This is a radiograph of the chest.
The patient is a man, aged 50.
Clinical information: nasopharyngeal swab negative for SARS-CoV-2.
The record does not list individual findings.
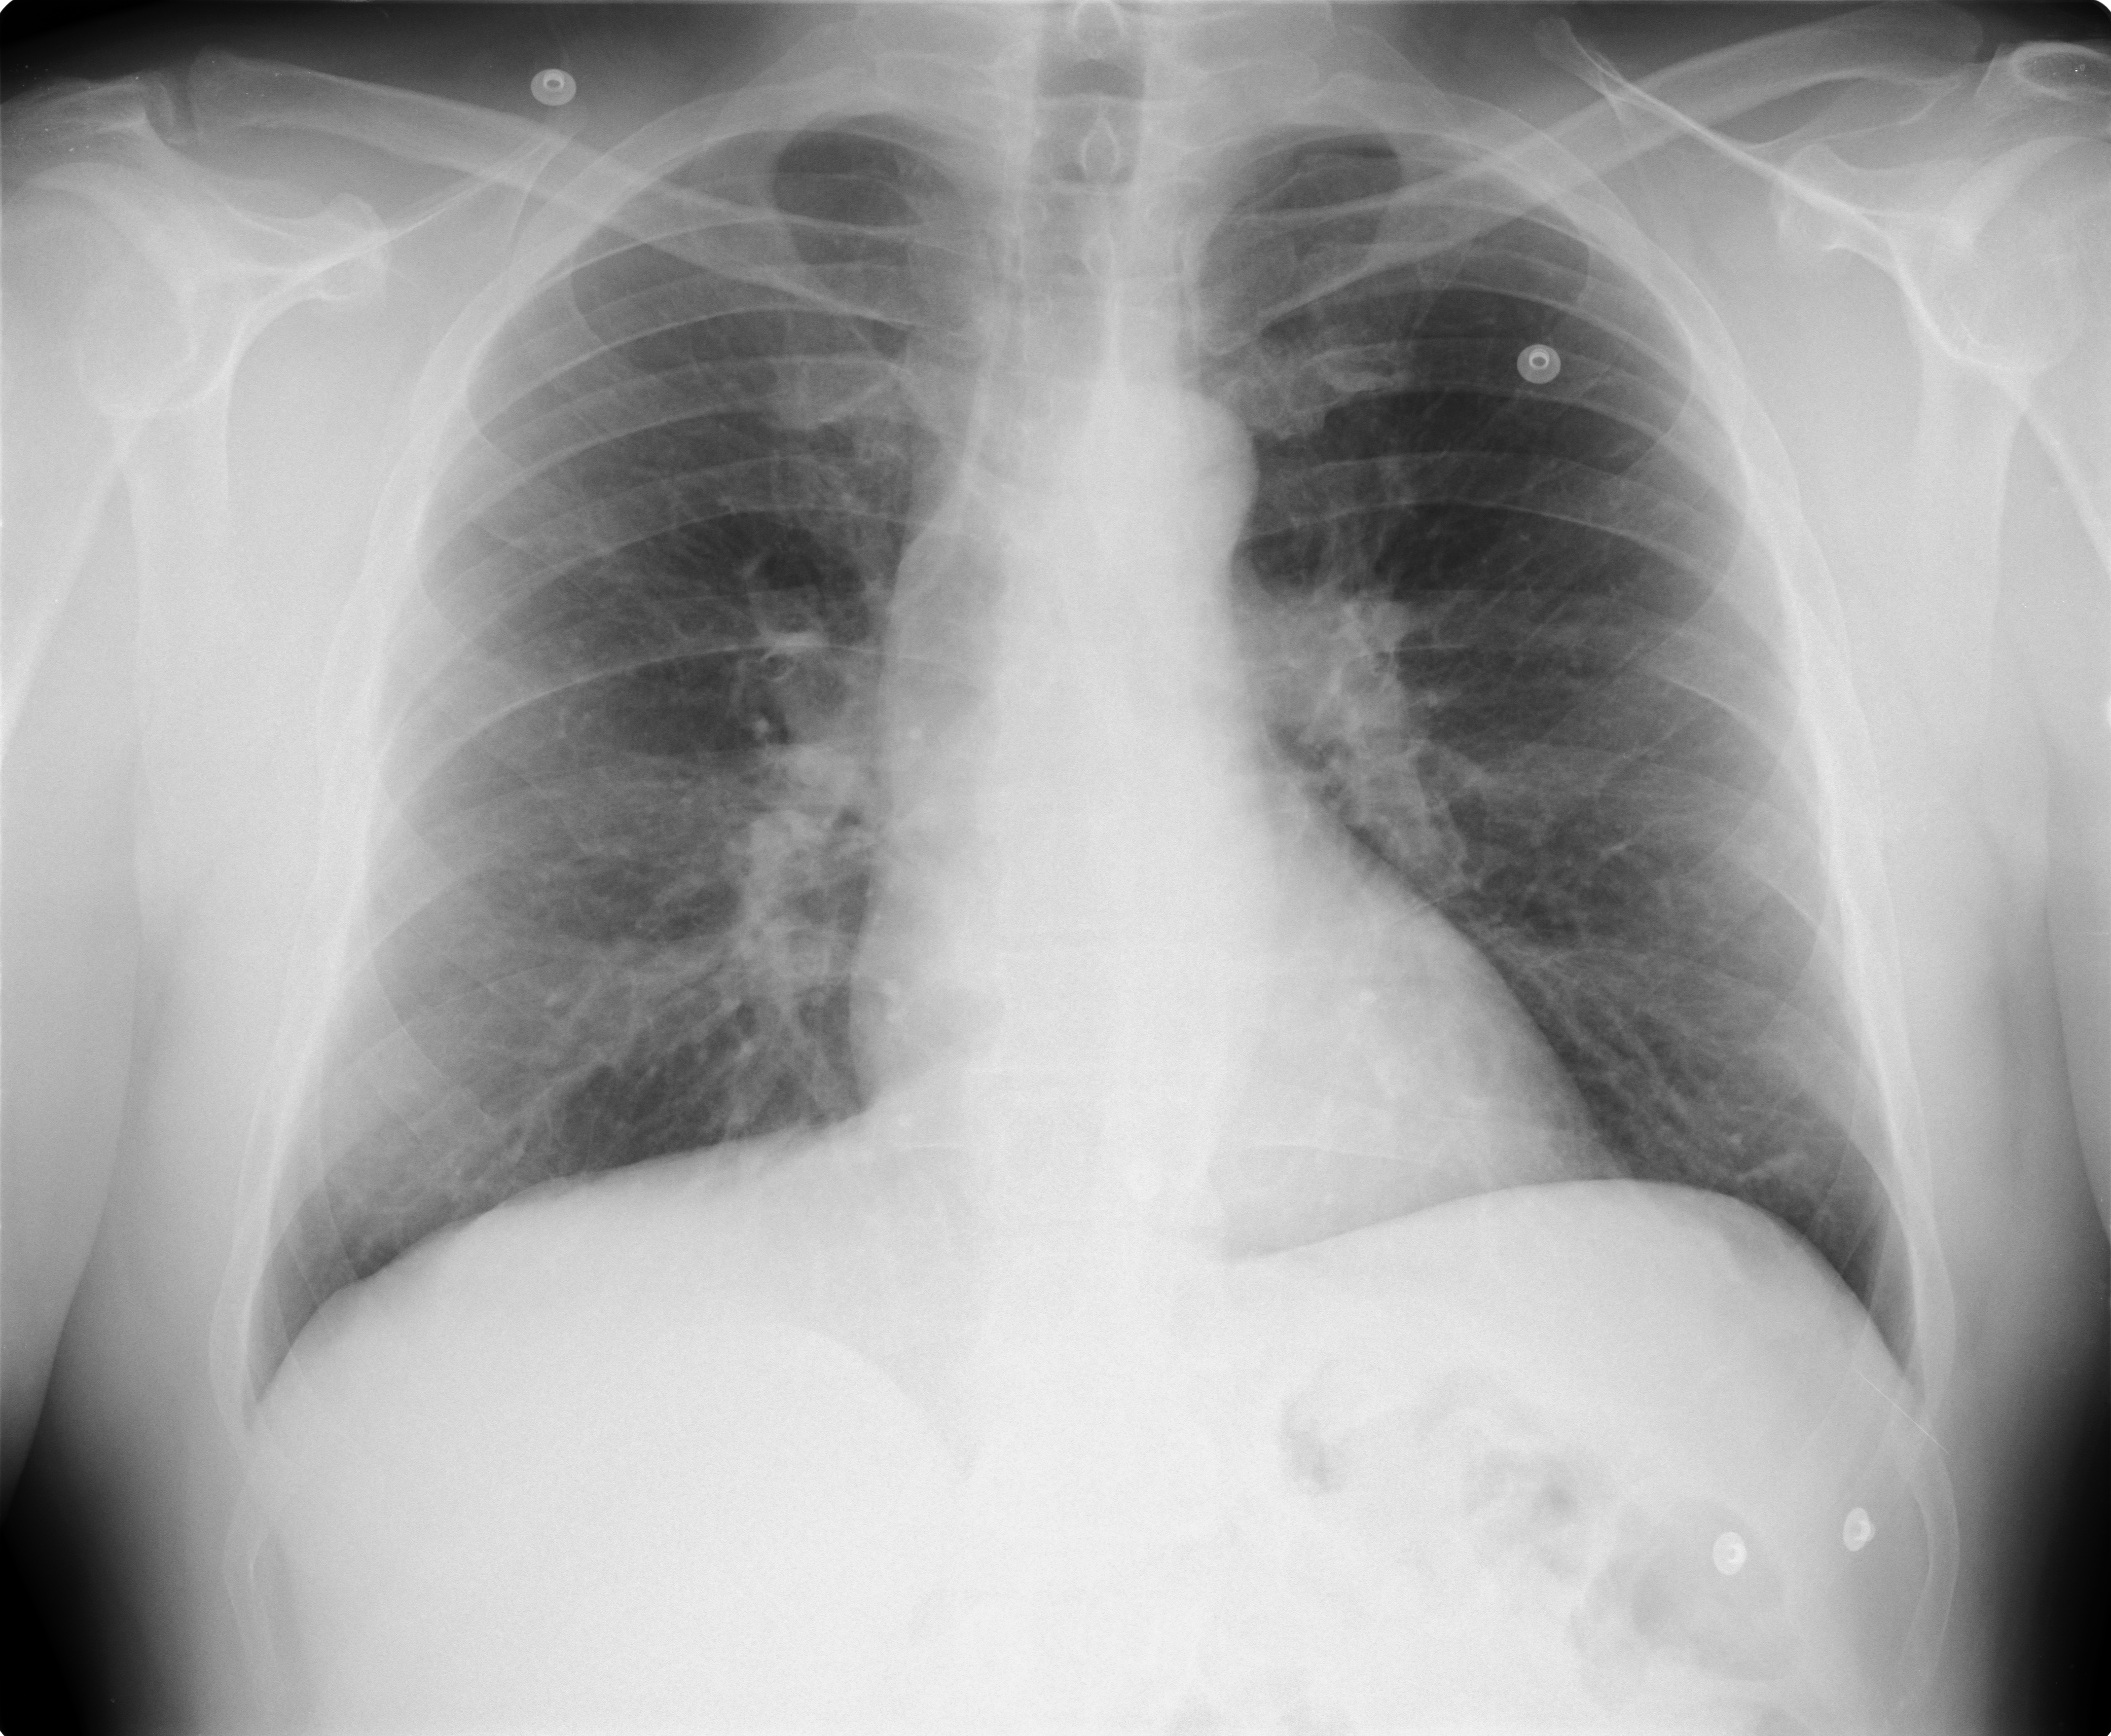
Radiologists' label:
No apparent lung abnormality.